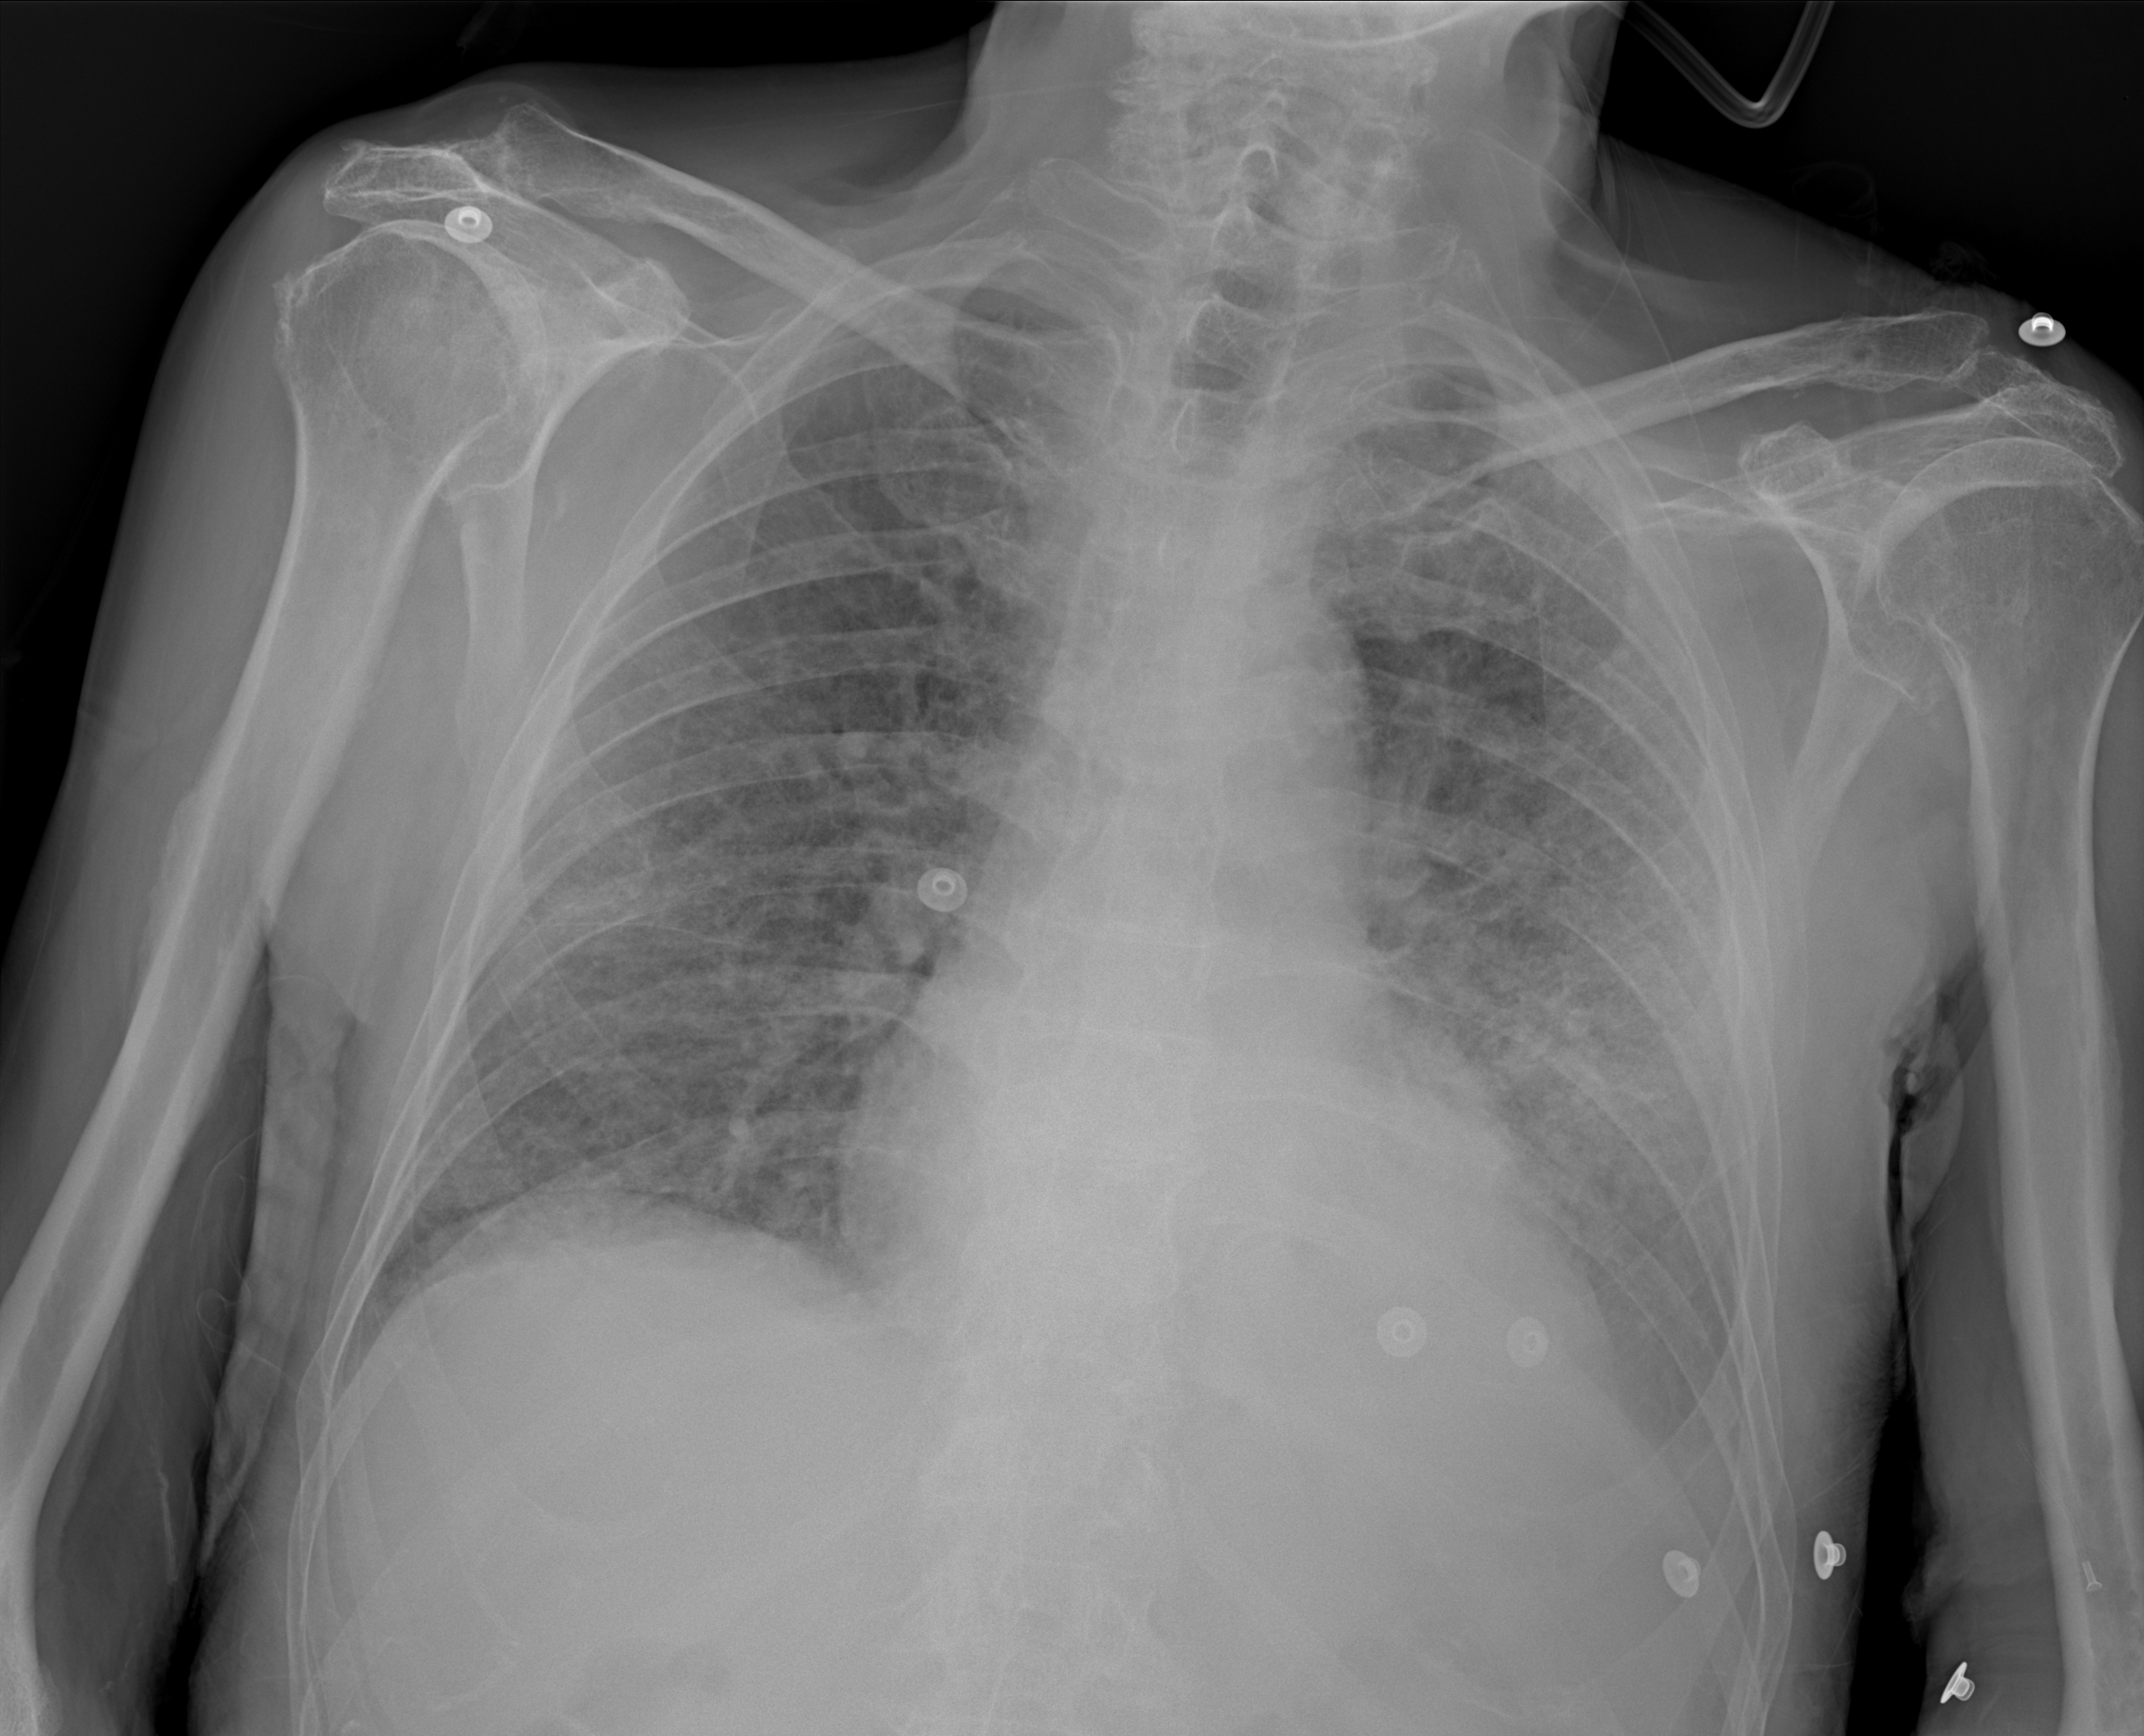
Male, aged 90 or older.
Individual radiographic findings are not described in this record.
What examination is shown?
Examination: chest radiograph, single AP view.
Laboratory testing of a nasopharyngeal swab was positive for SARS-CoV-2.
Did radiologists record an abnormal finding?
Yes. The examination was labelled abnormal by radiologists.